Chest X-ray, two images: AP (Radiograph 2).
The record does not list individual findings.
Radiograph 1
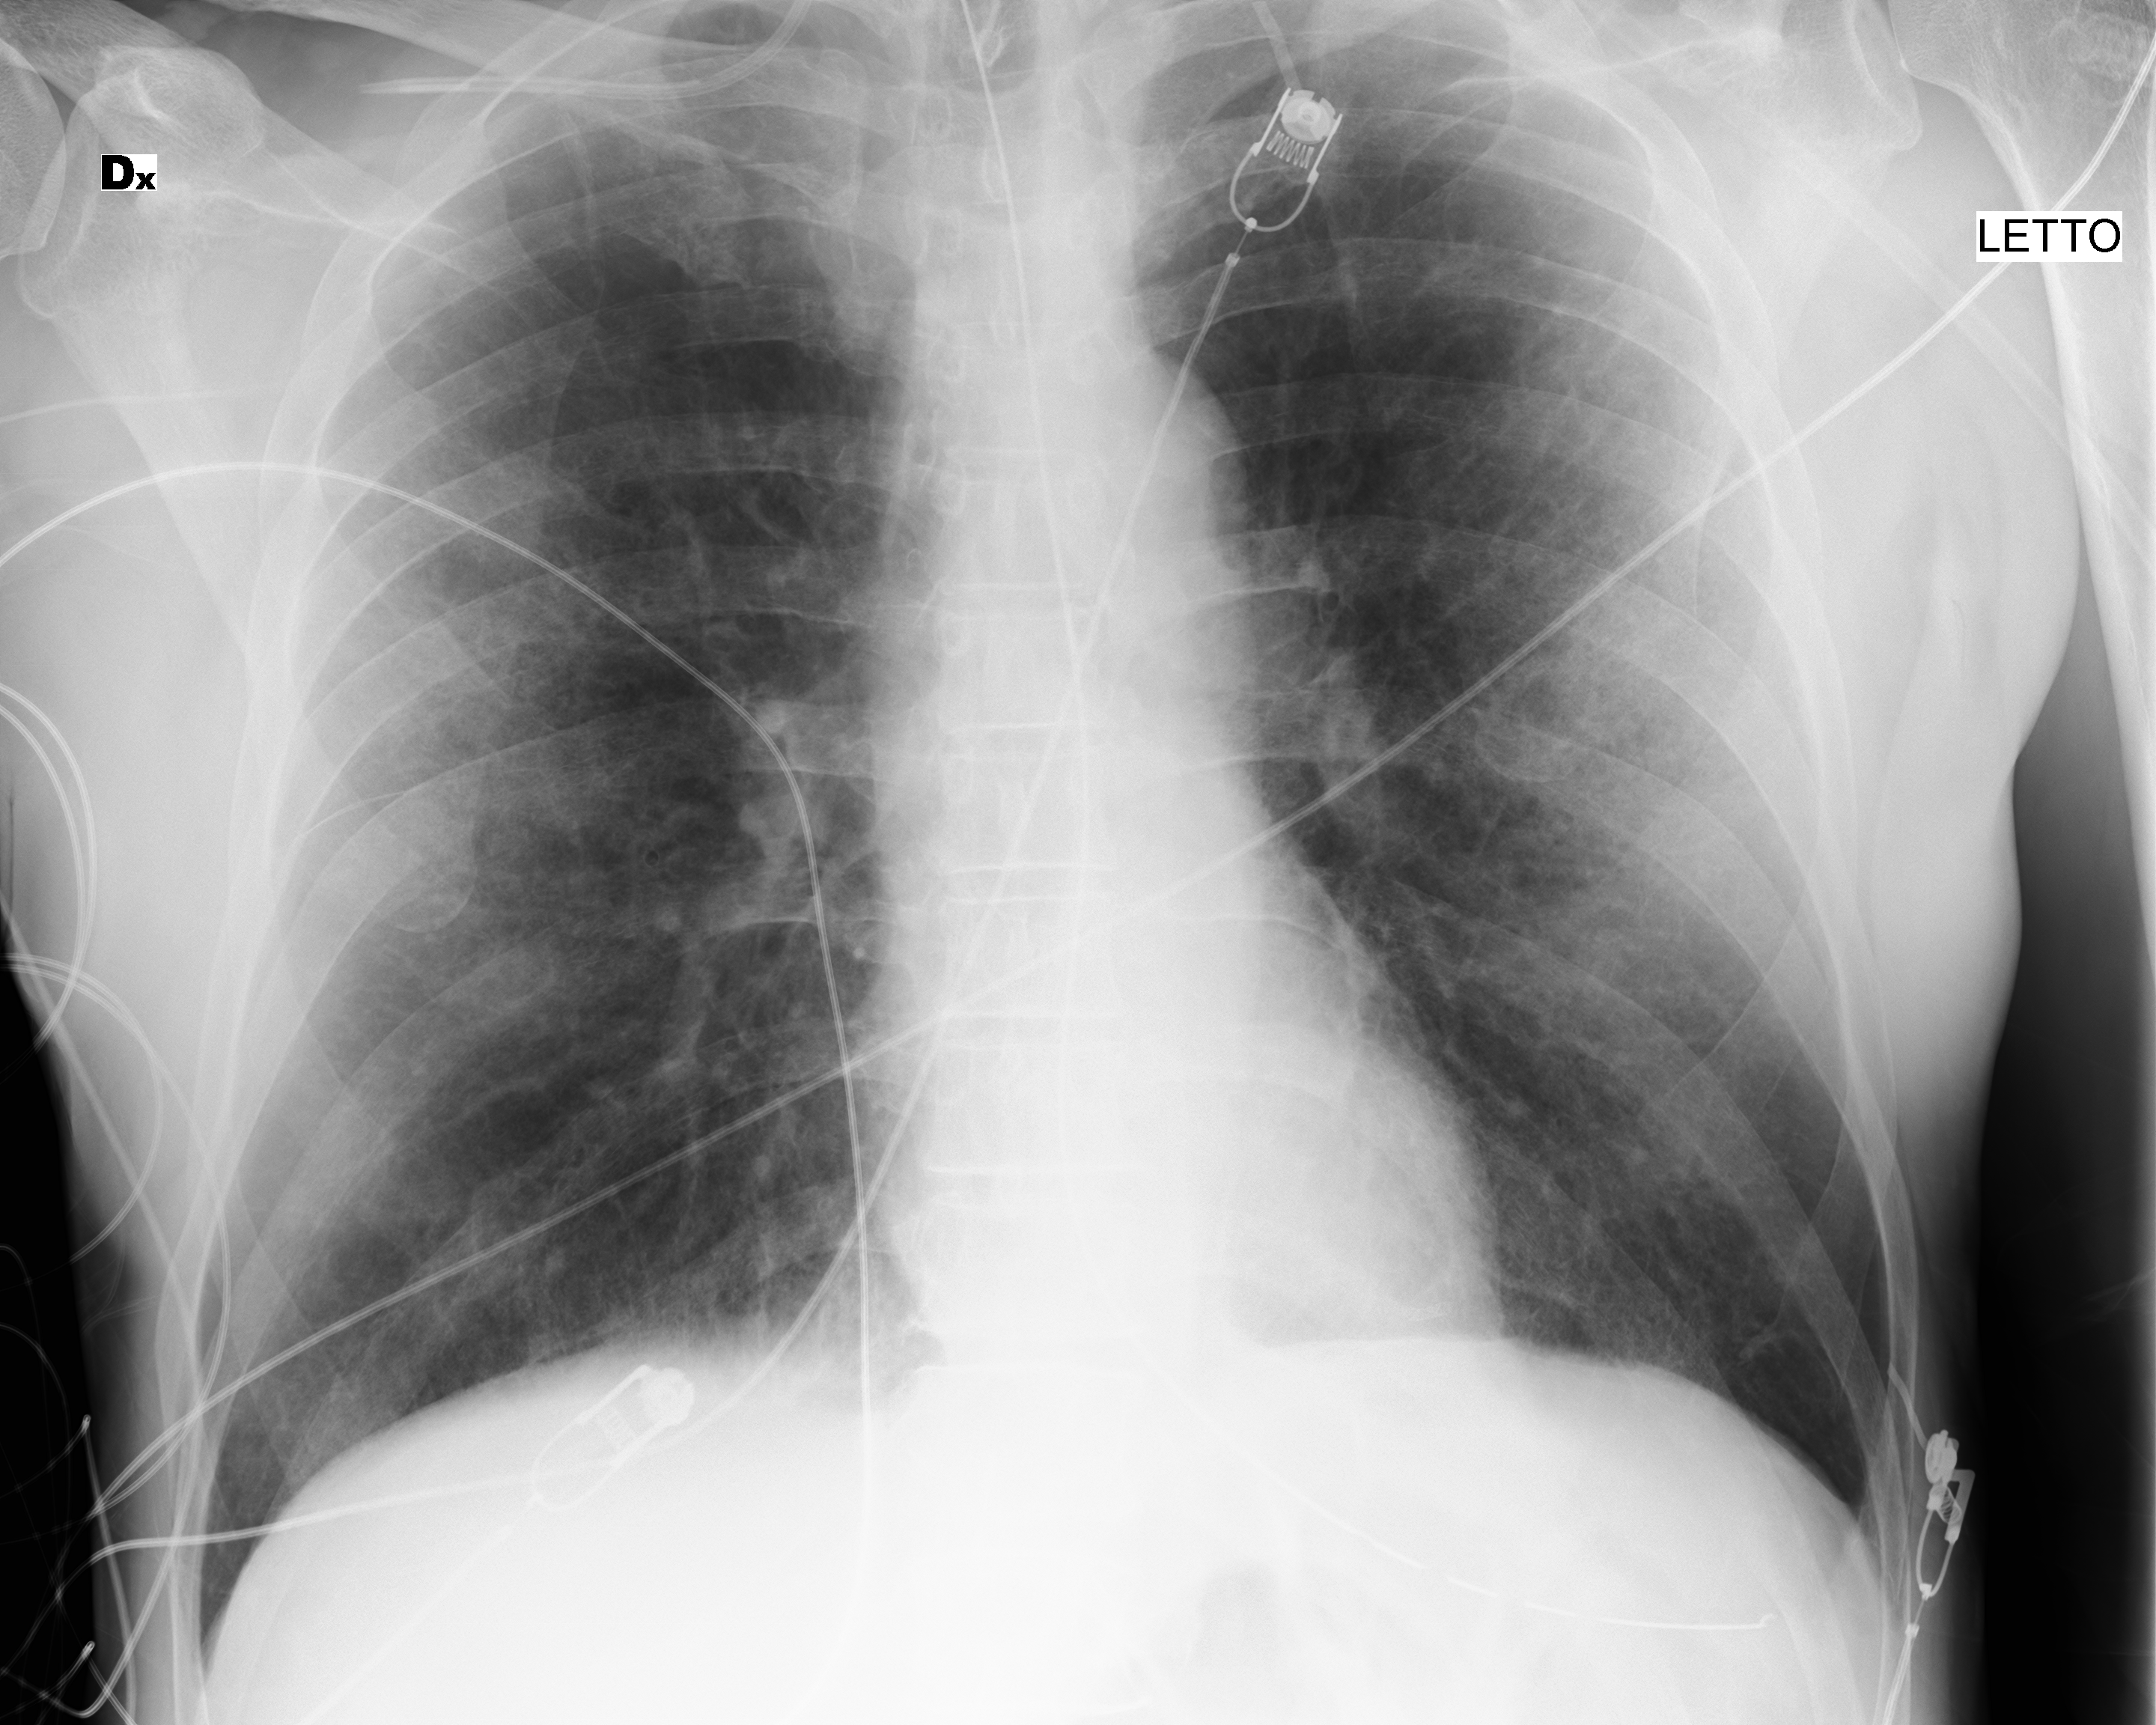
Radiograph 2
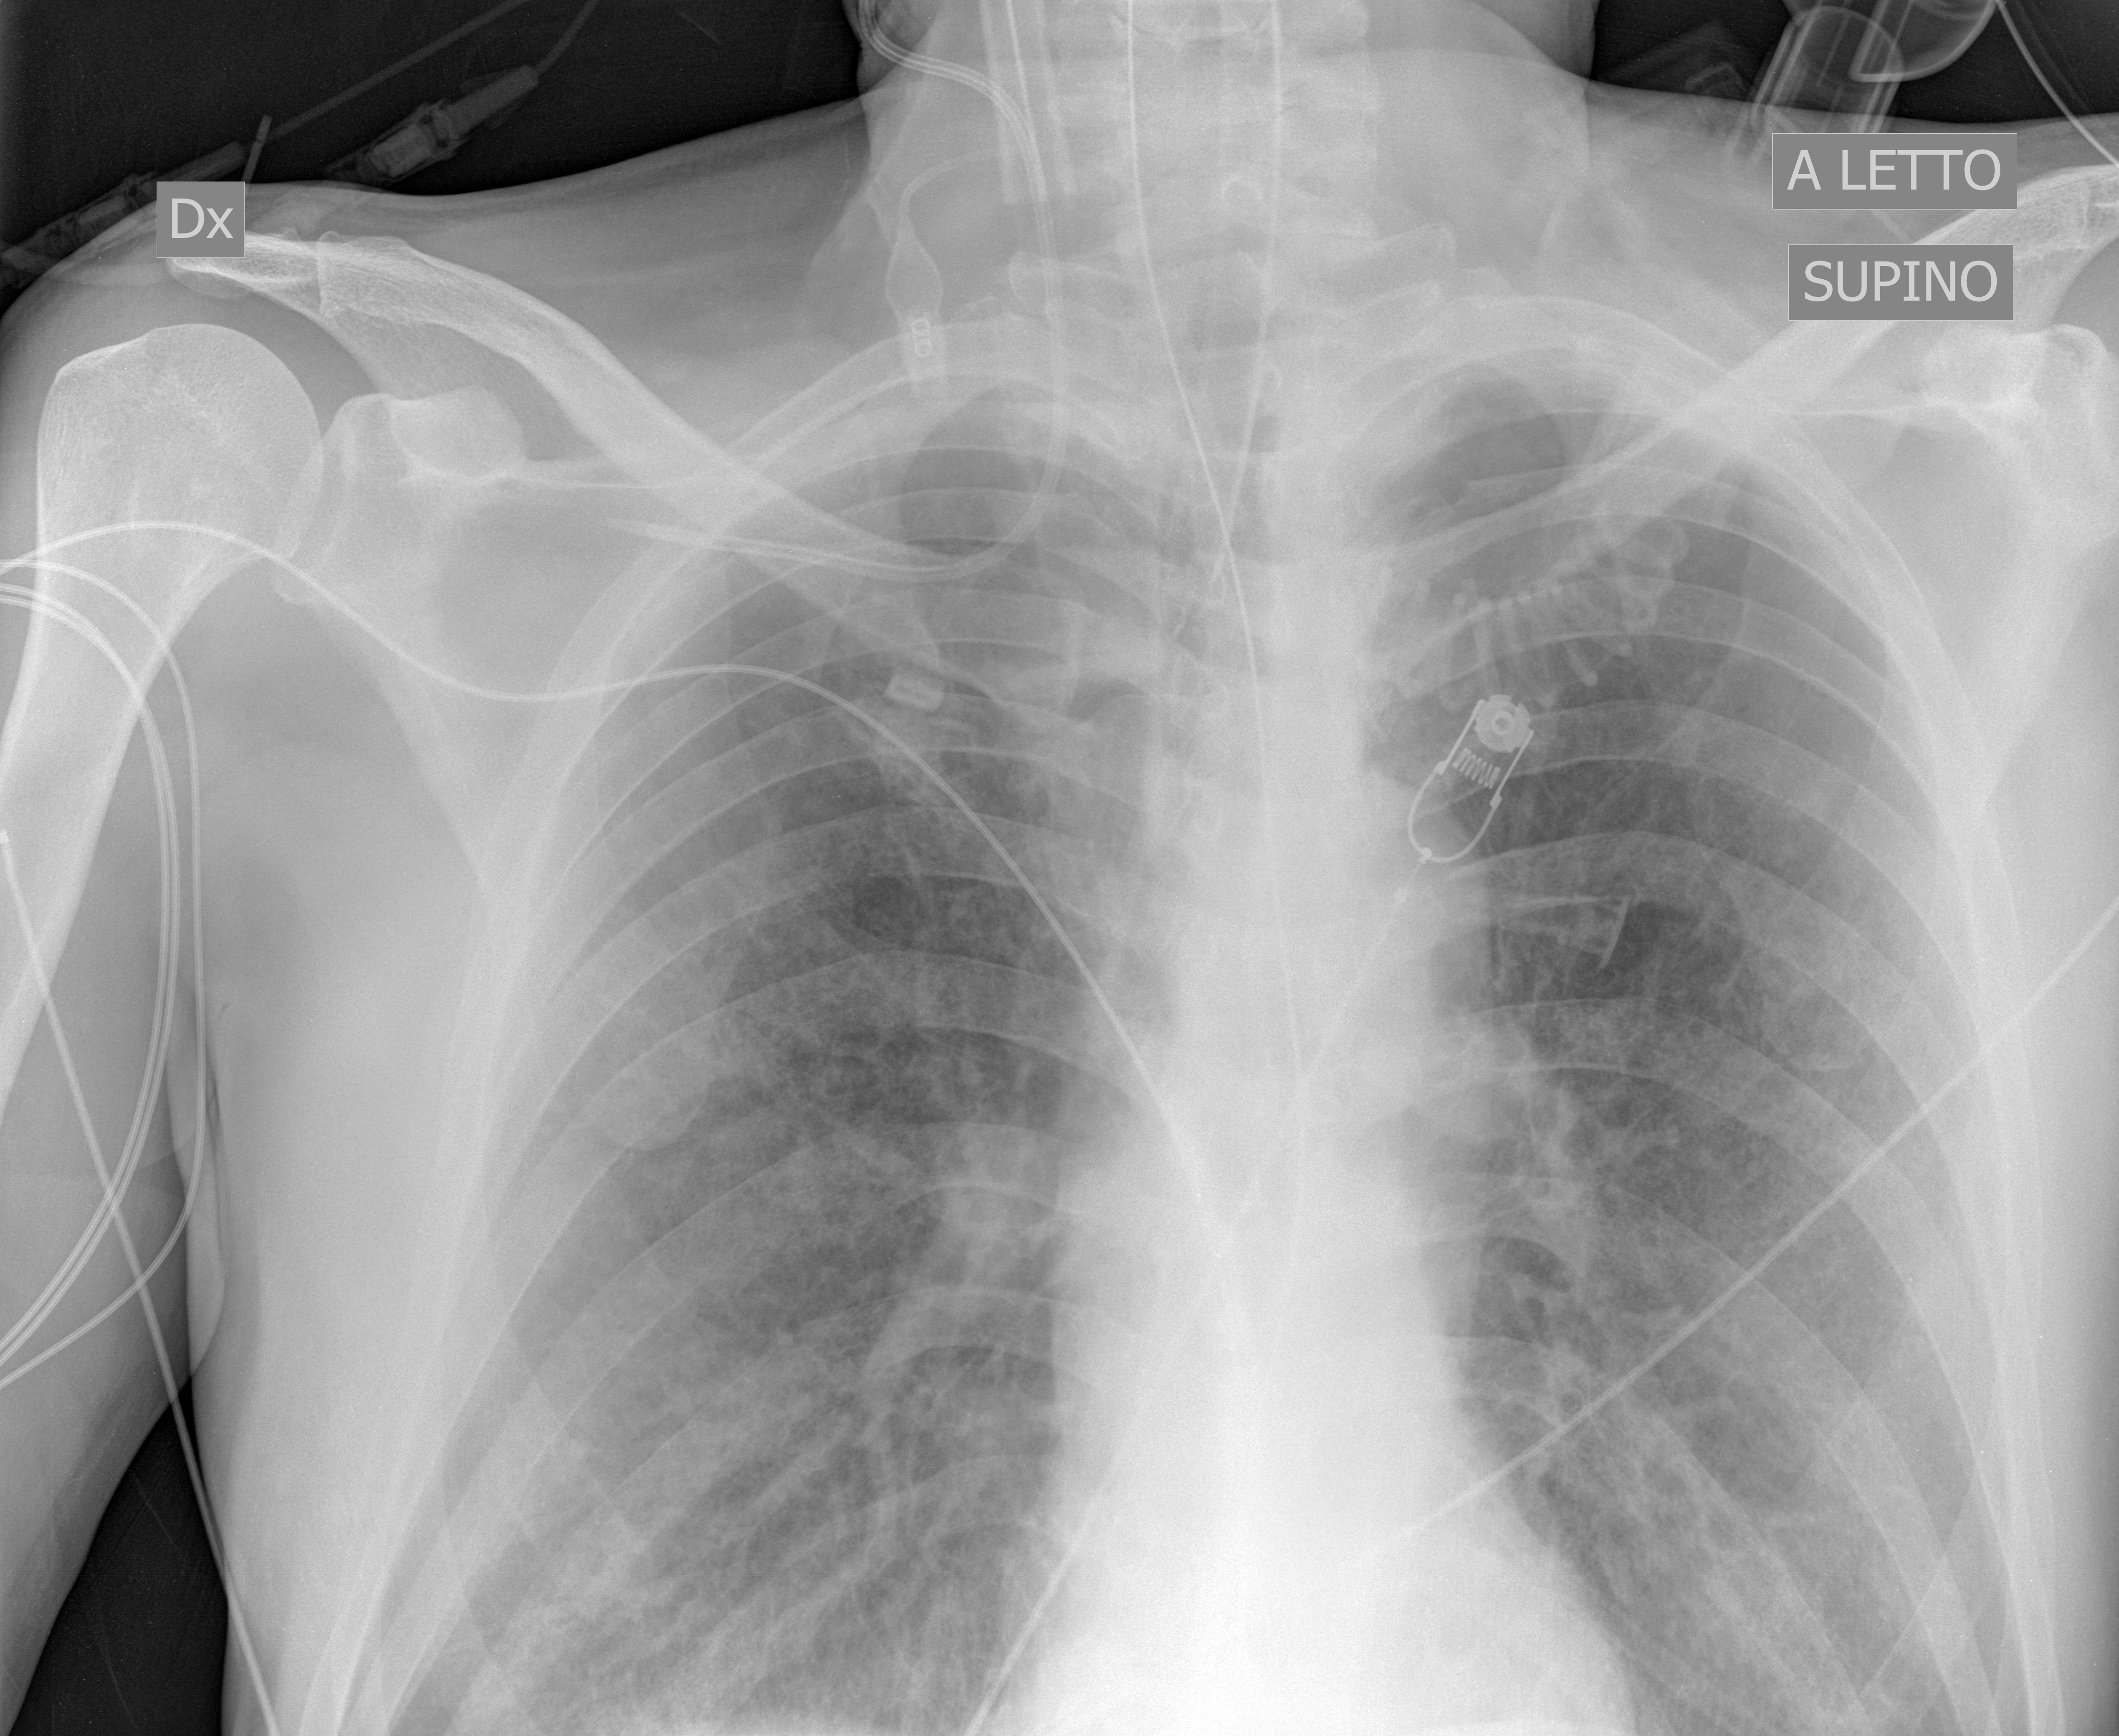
COVID-19 swab: positive (virus detected)